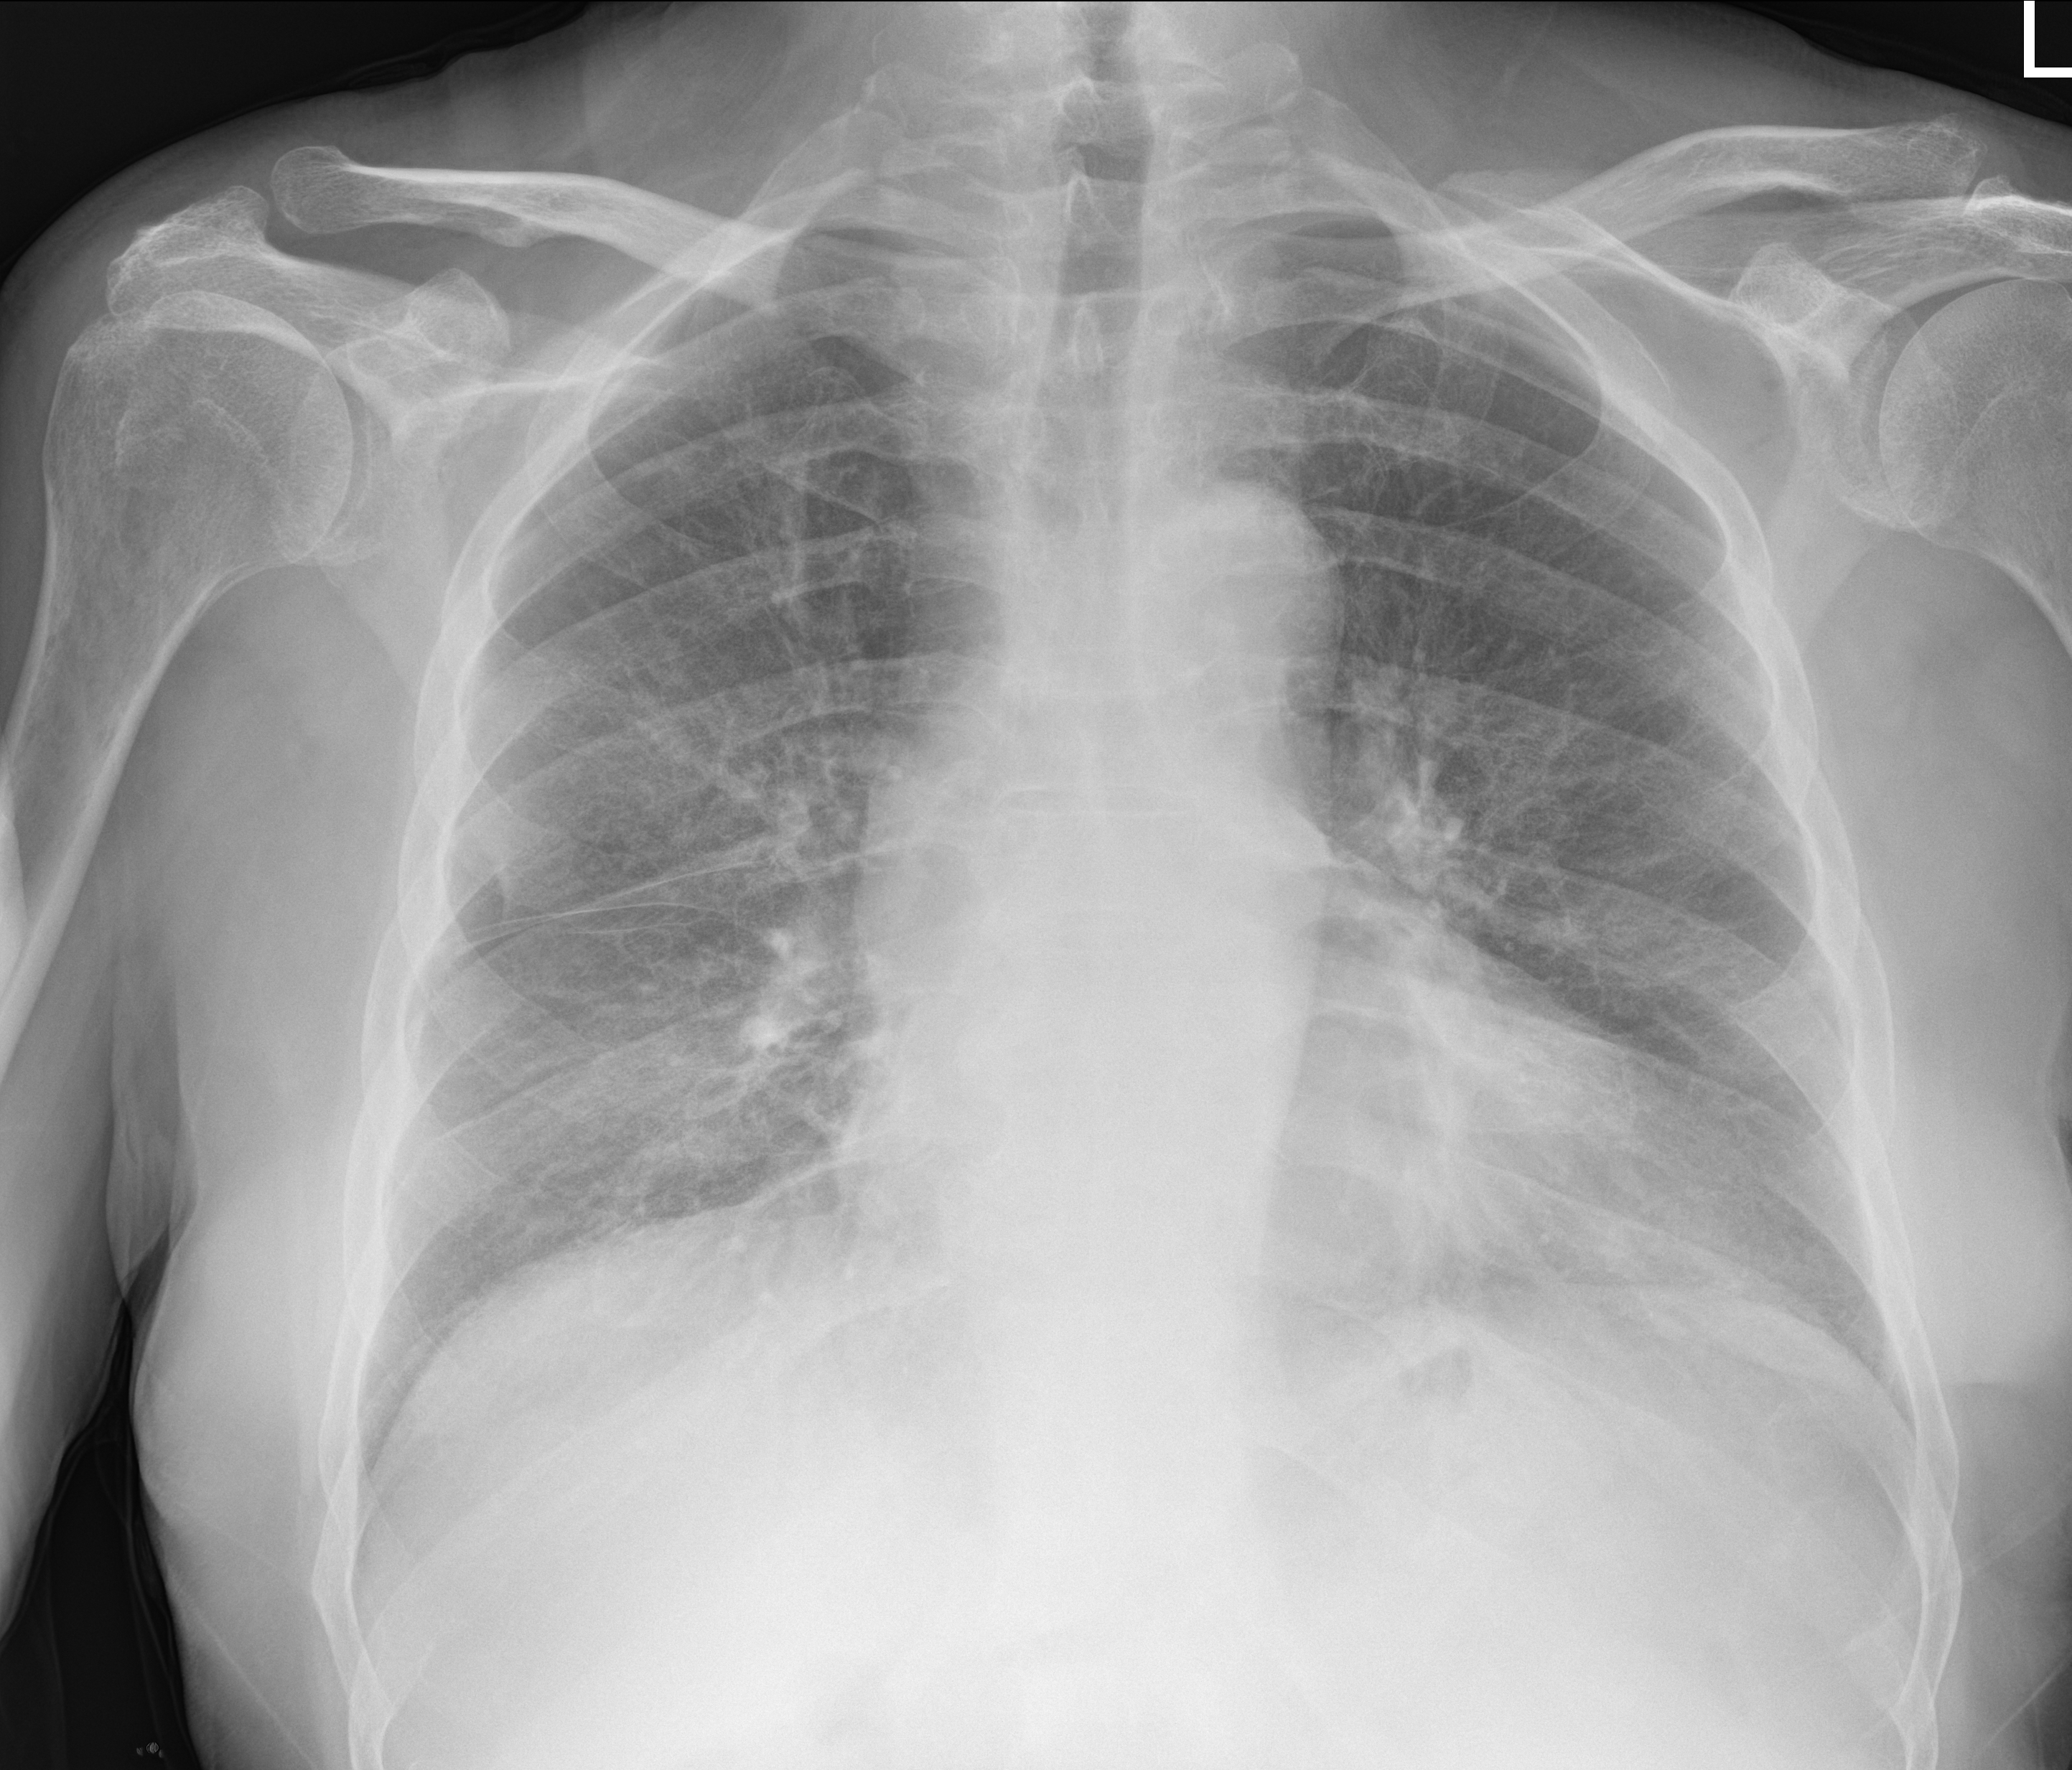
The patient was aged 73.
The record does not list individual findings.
Examination: chest X-ray
Projection: PA
Sex: male
COVID-19 swab: positive